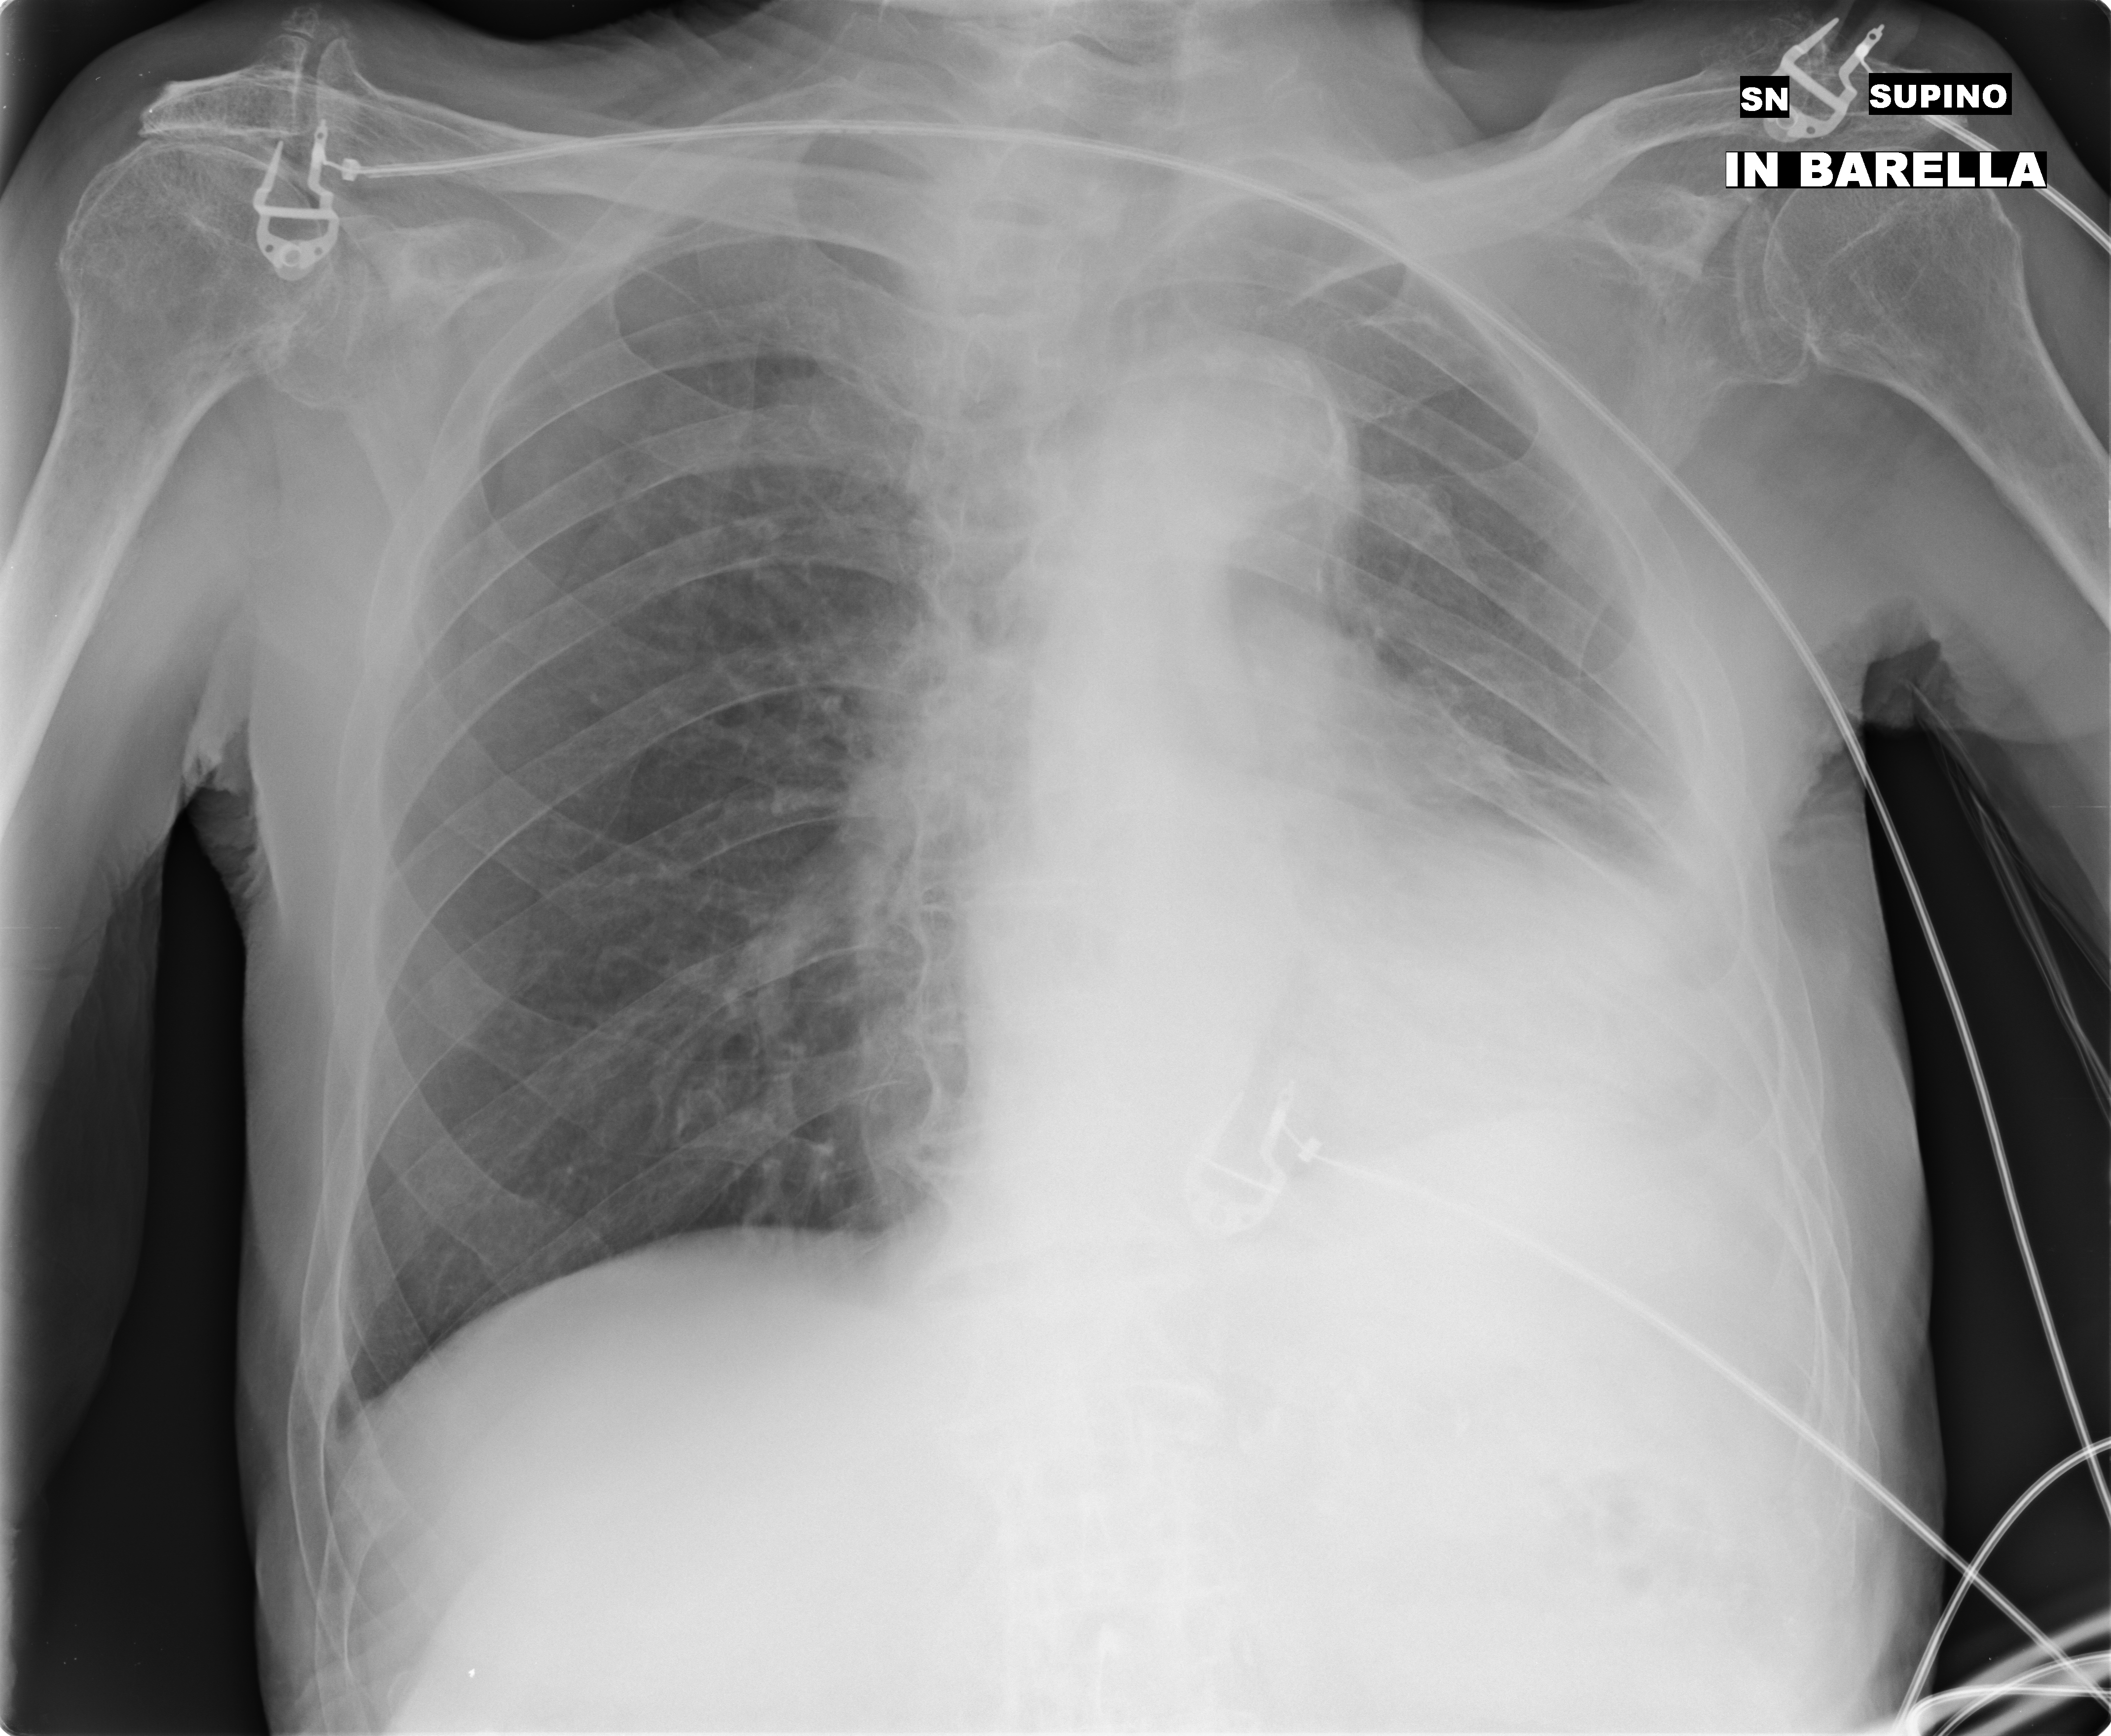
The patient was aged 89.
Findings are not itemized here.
{
  "study": "chest radiograph",
  "patient_sex": "male",
  "sars_cov_2_swab": "negative",
  "radiologist_label": "abnormal (finding recorded)"
}